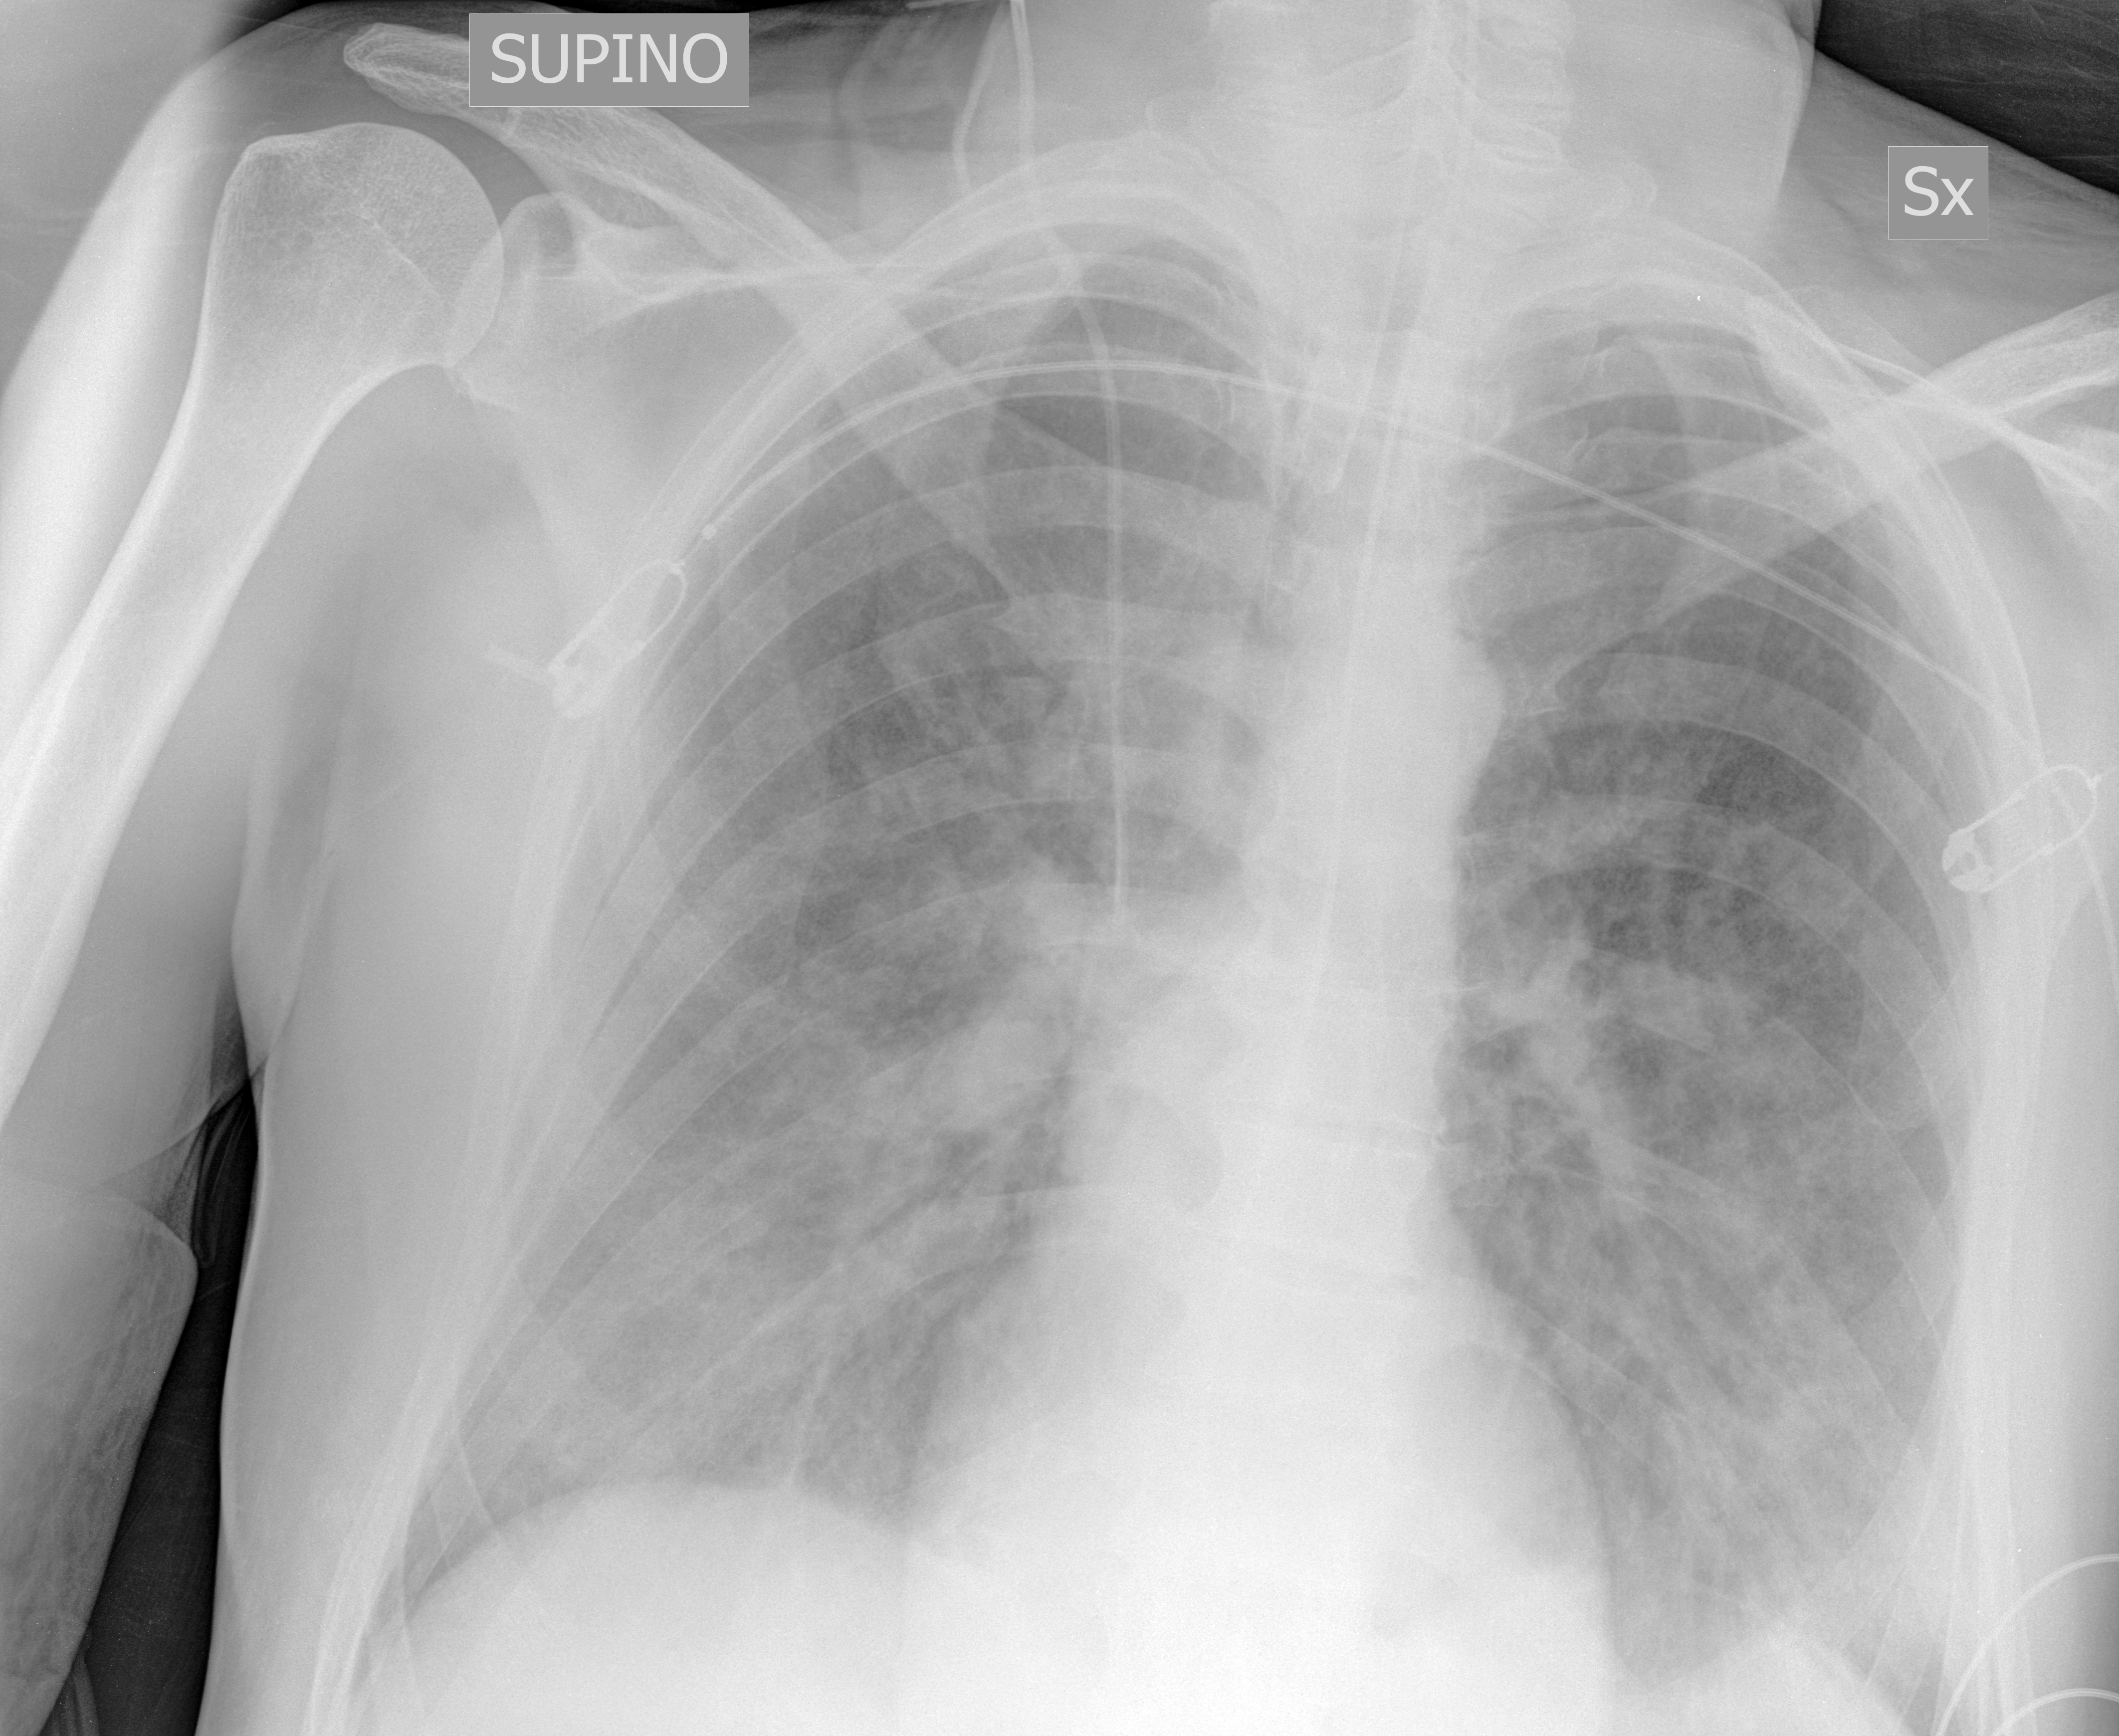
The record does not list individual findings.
{
  "study": "chest radiograph",
  "view": "anteroposterior (AP)",
  "sars_cov_2_swab": "positive (virus detected)"
}